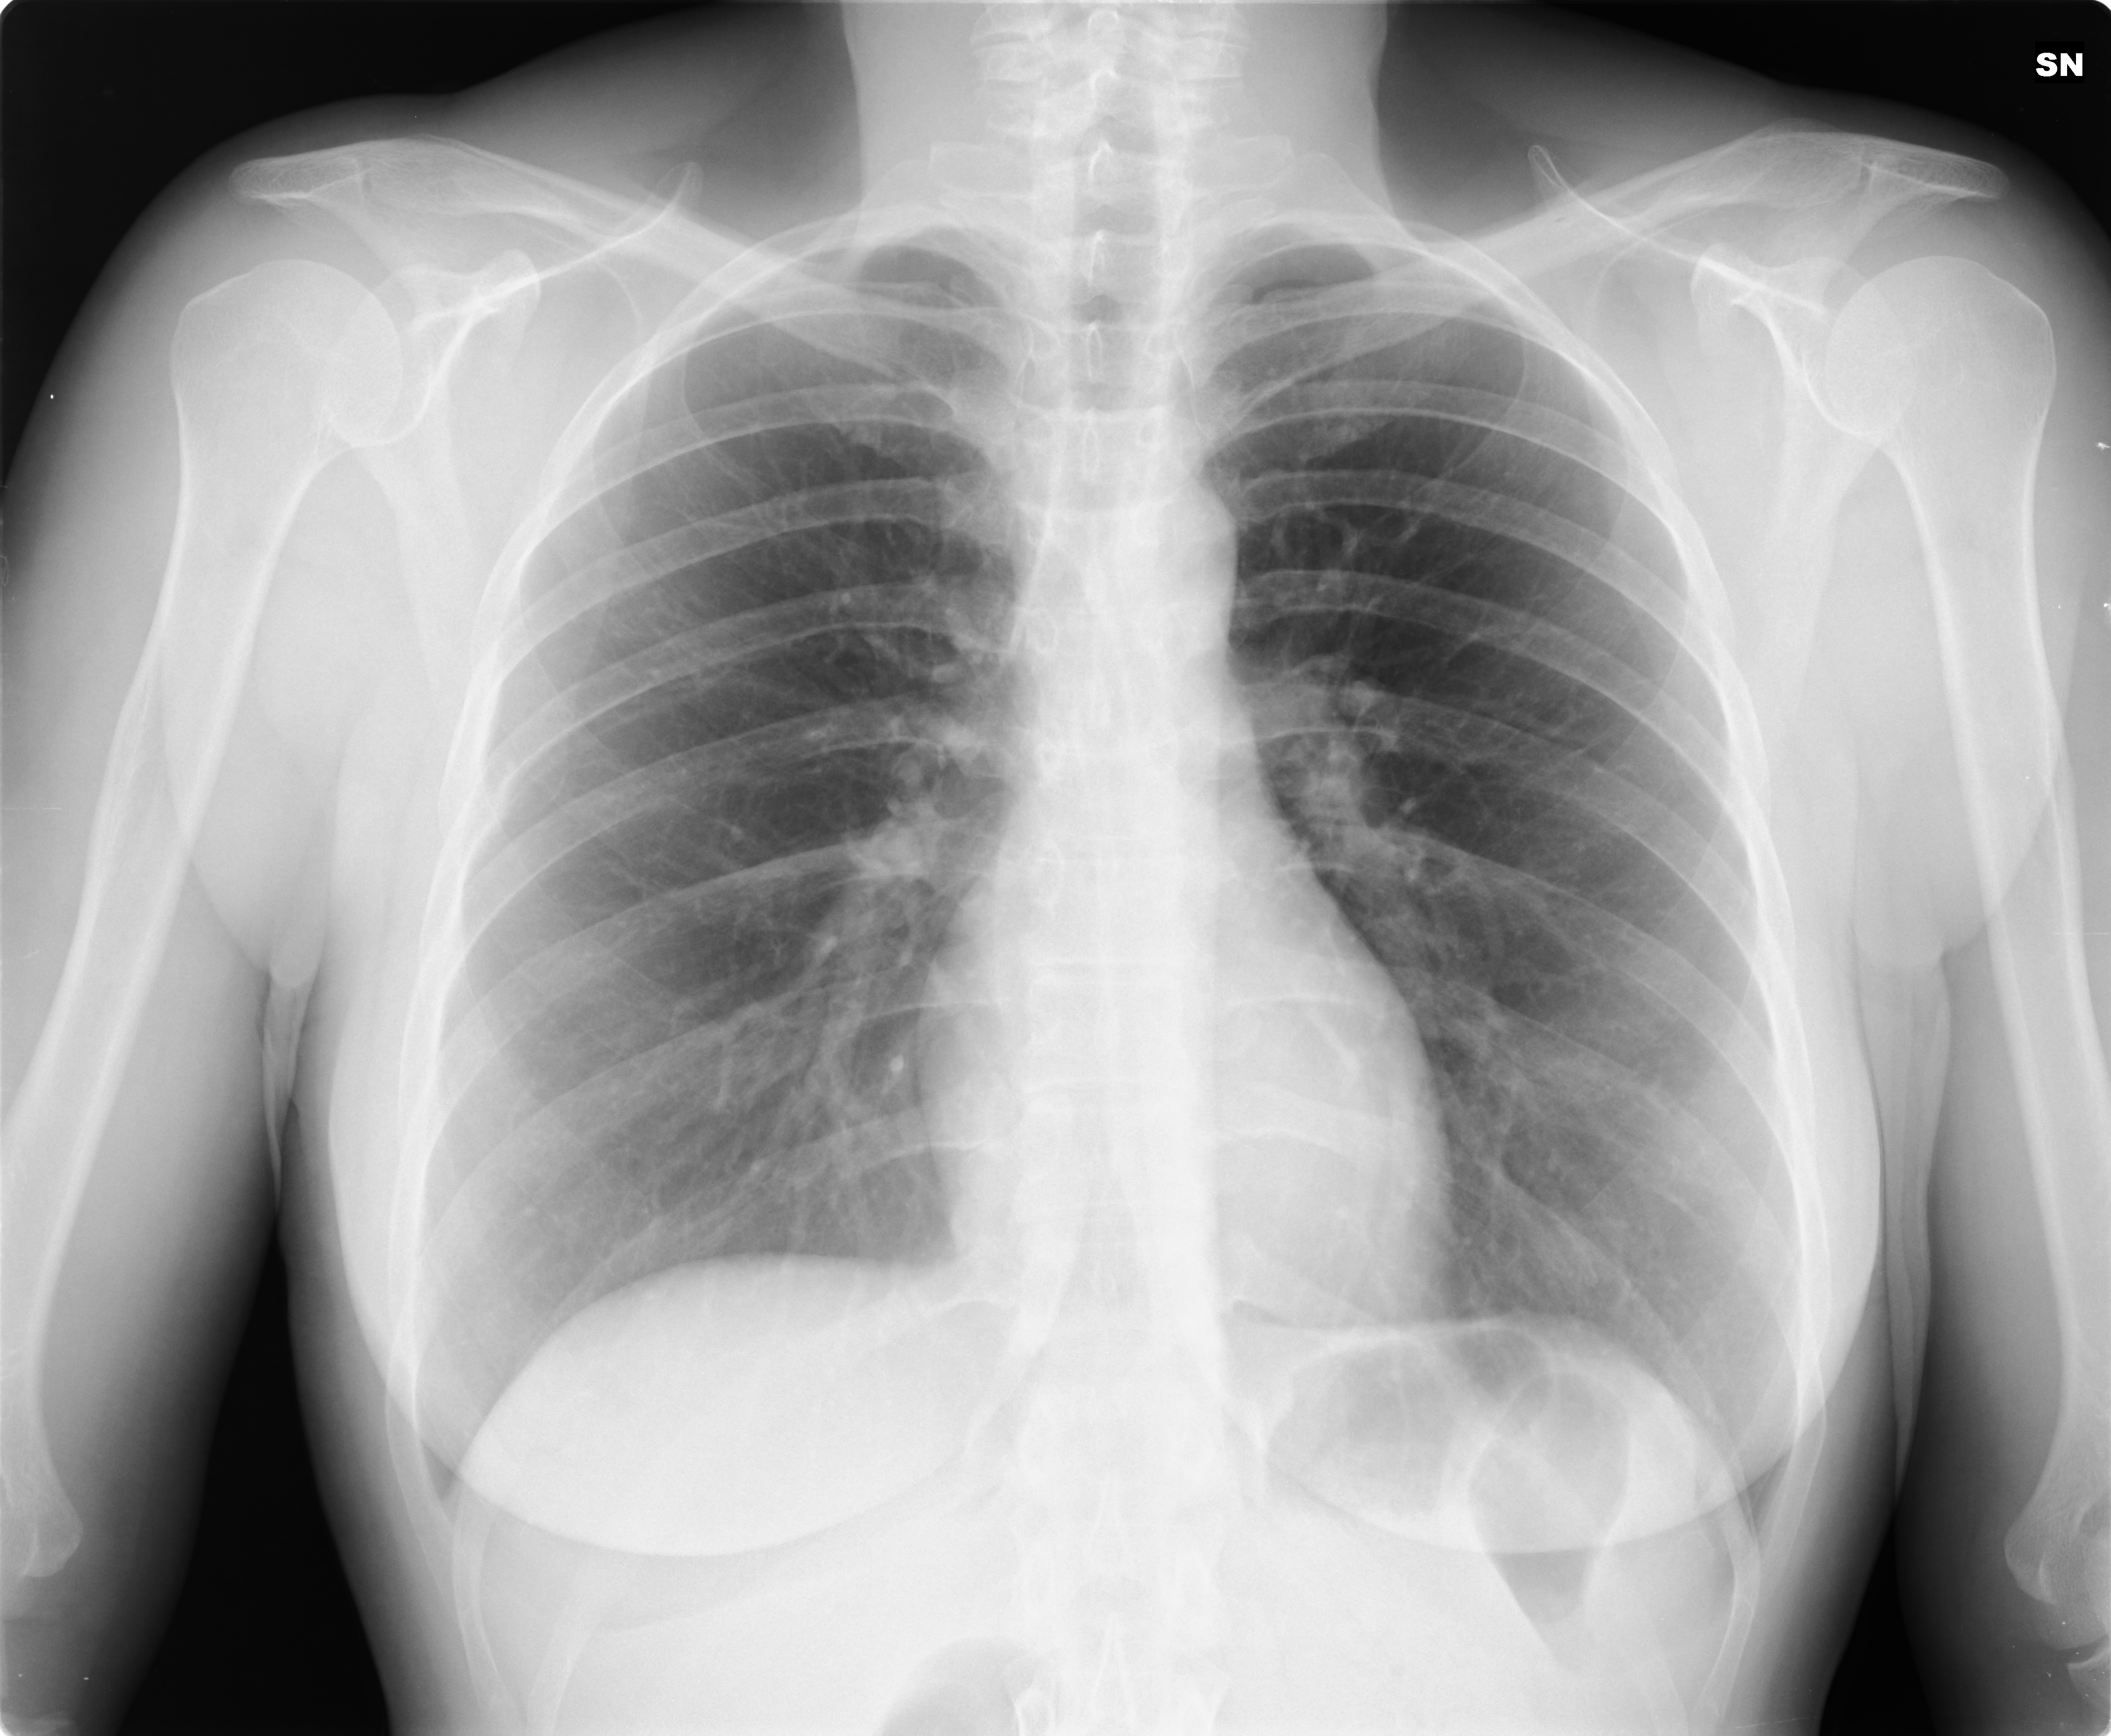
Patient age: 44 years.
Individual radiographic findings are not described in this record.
{
  "study": "CXR",
  "patient_sex": "female",
  "sars_cov_2_swab": "positive (virus detected)",
  "radiologist_label": "radiological finding recorded"
}